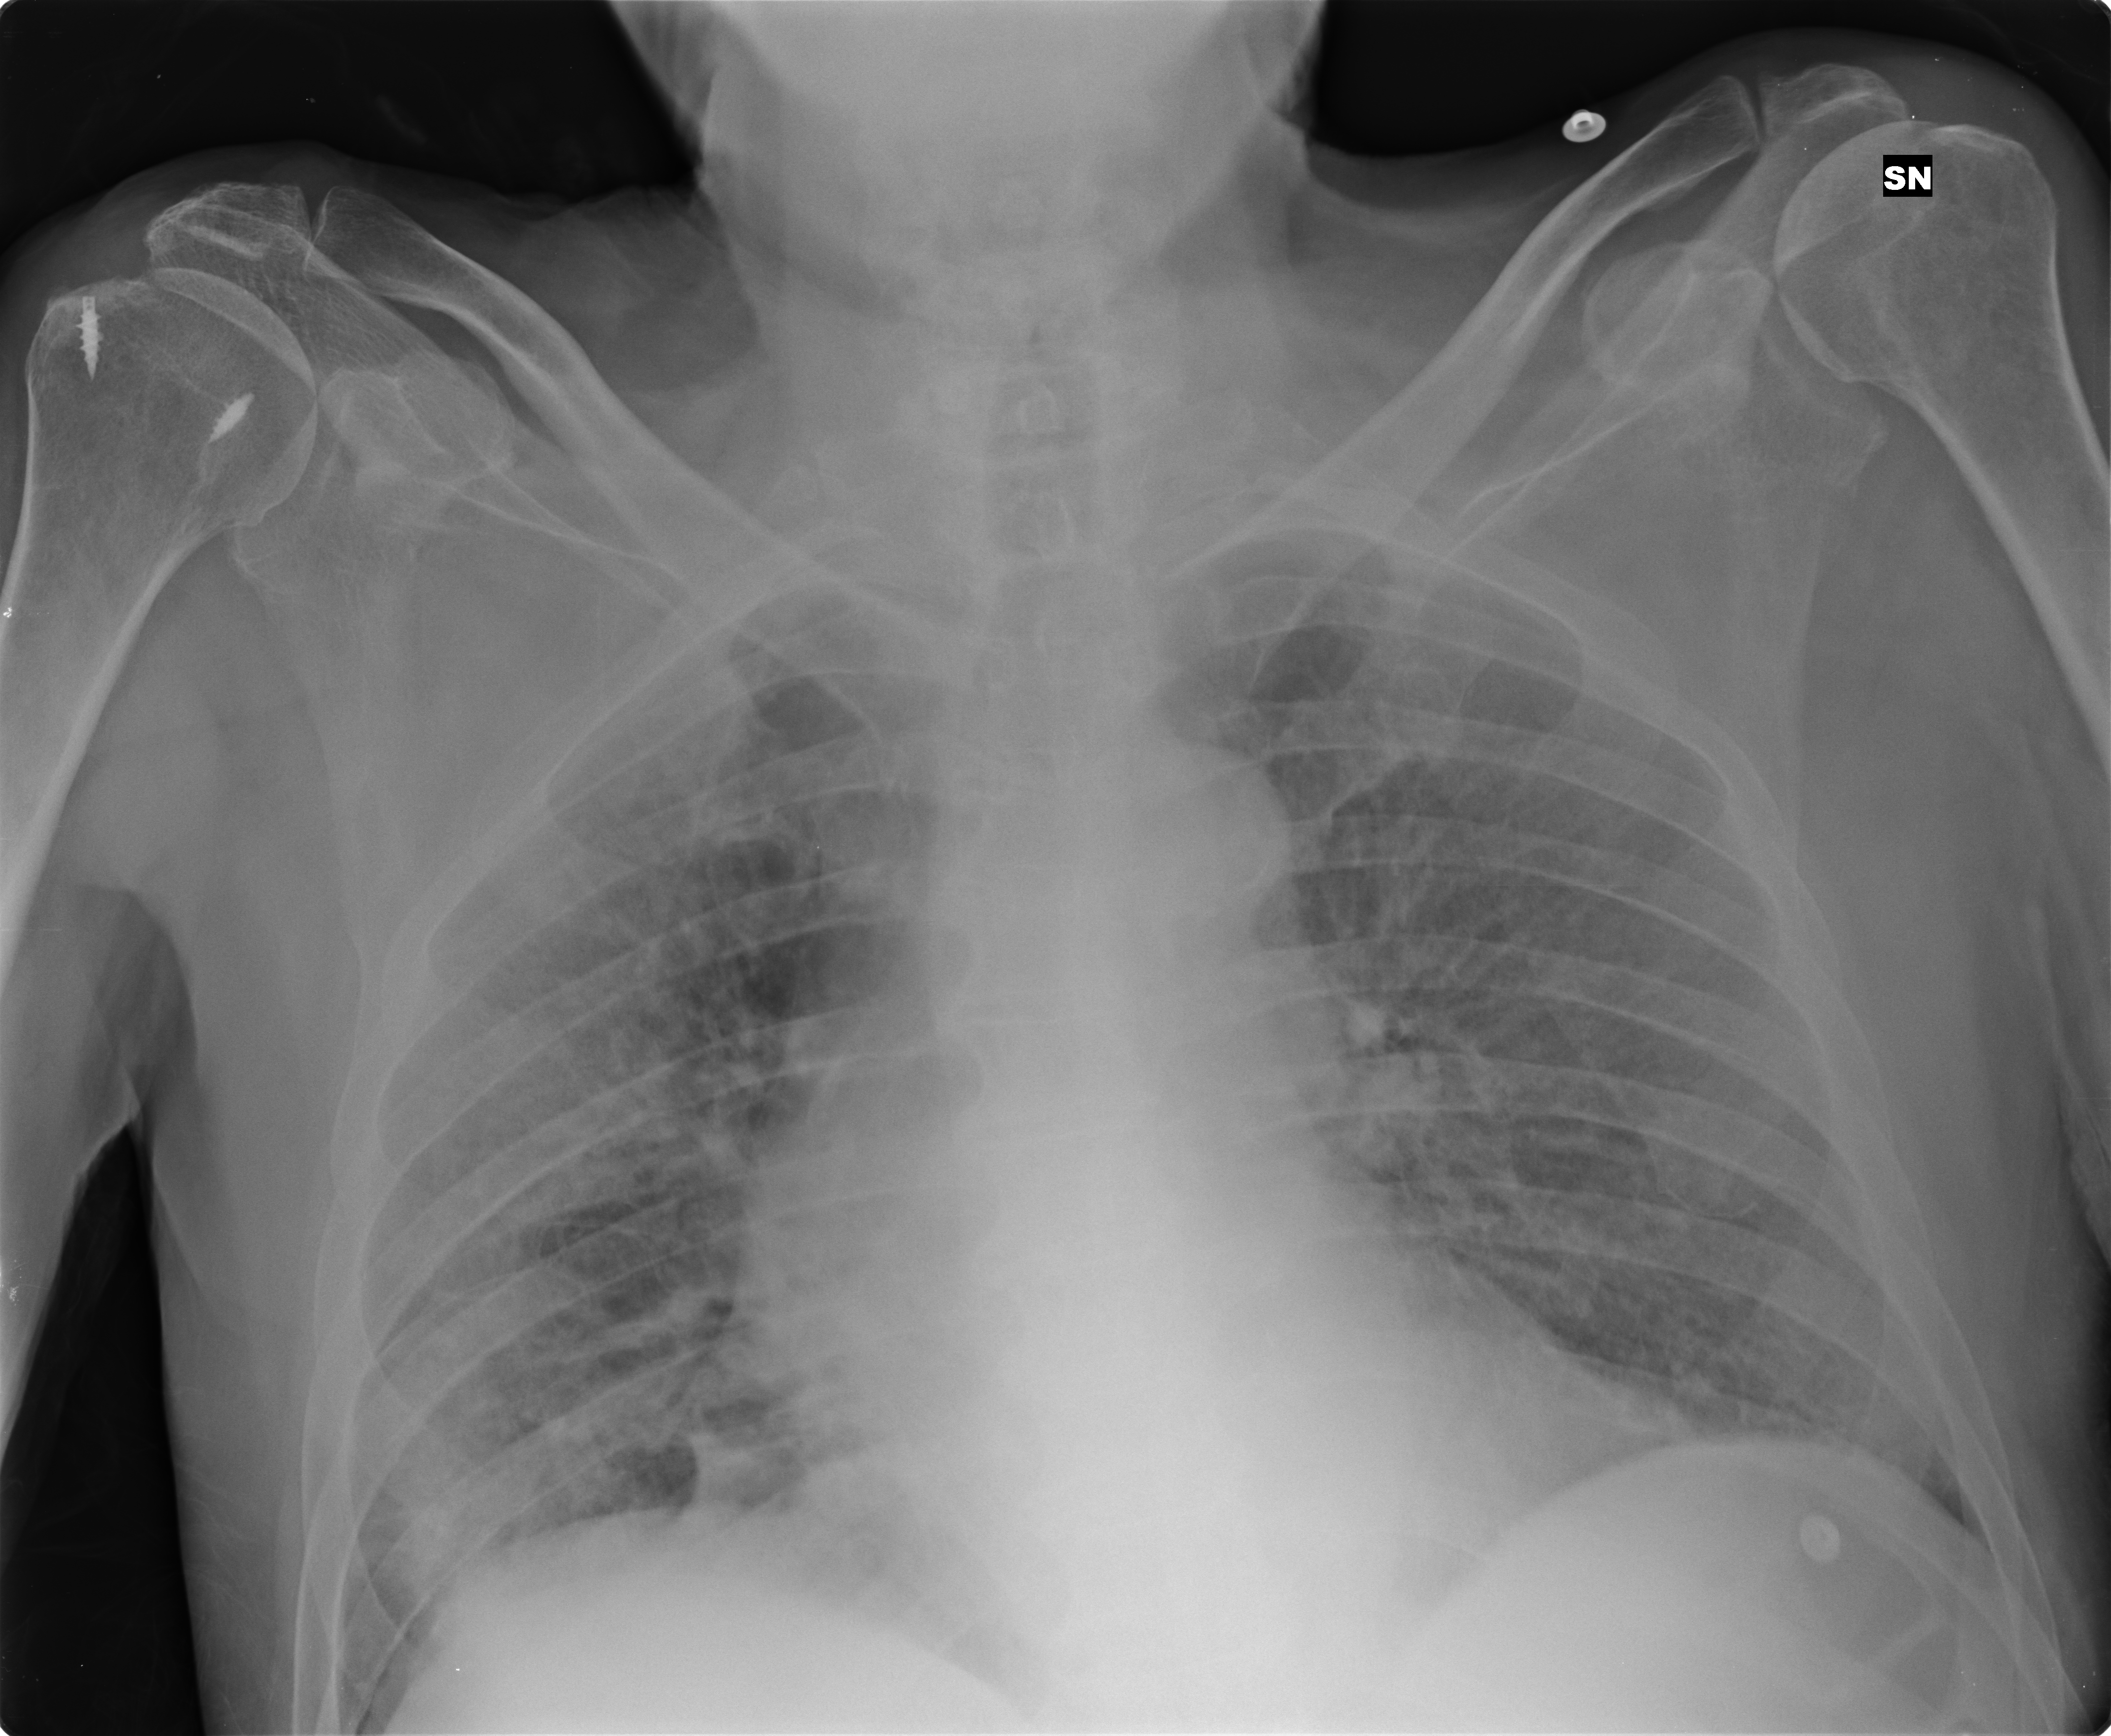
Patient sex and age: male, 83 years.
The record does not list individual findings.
Chest radiograph.
The patient's COVID-19 swab test came back positive.
Radiologists classed the examination as showing a radiological finding.